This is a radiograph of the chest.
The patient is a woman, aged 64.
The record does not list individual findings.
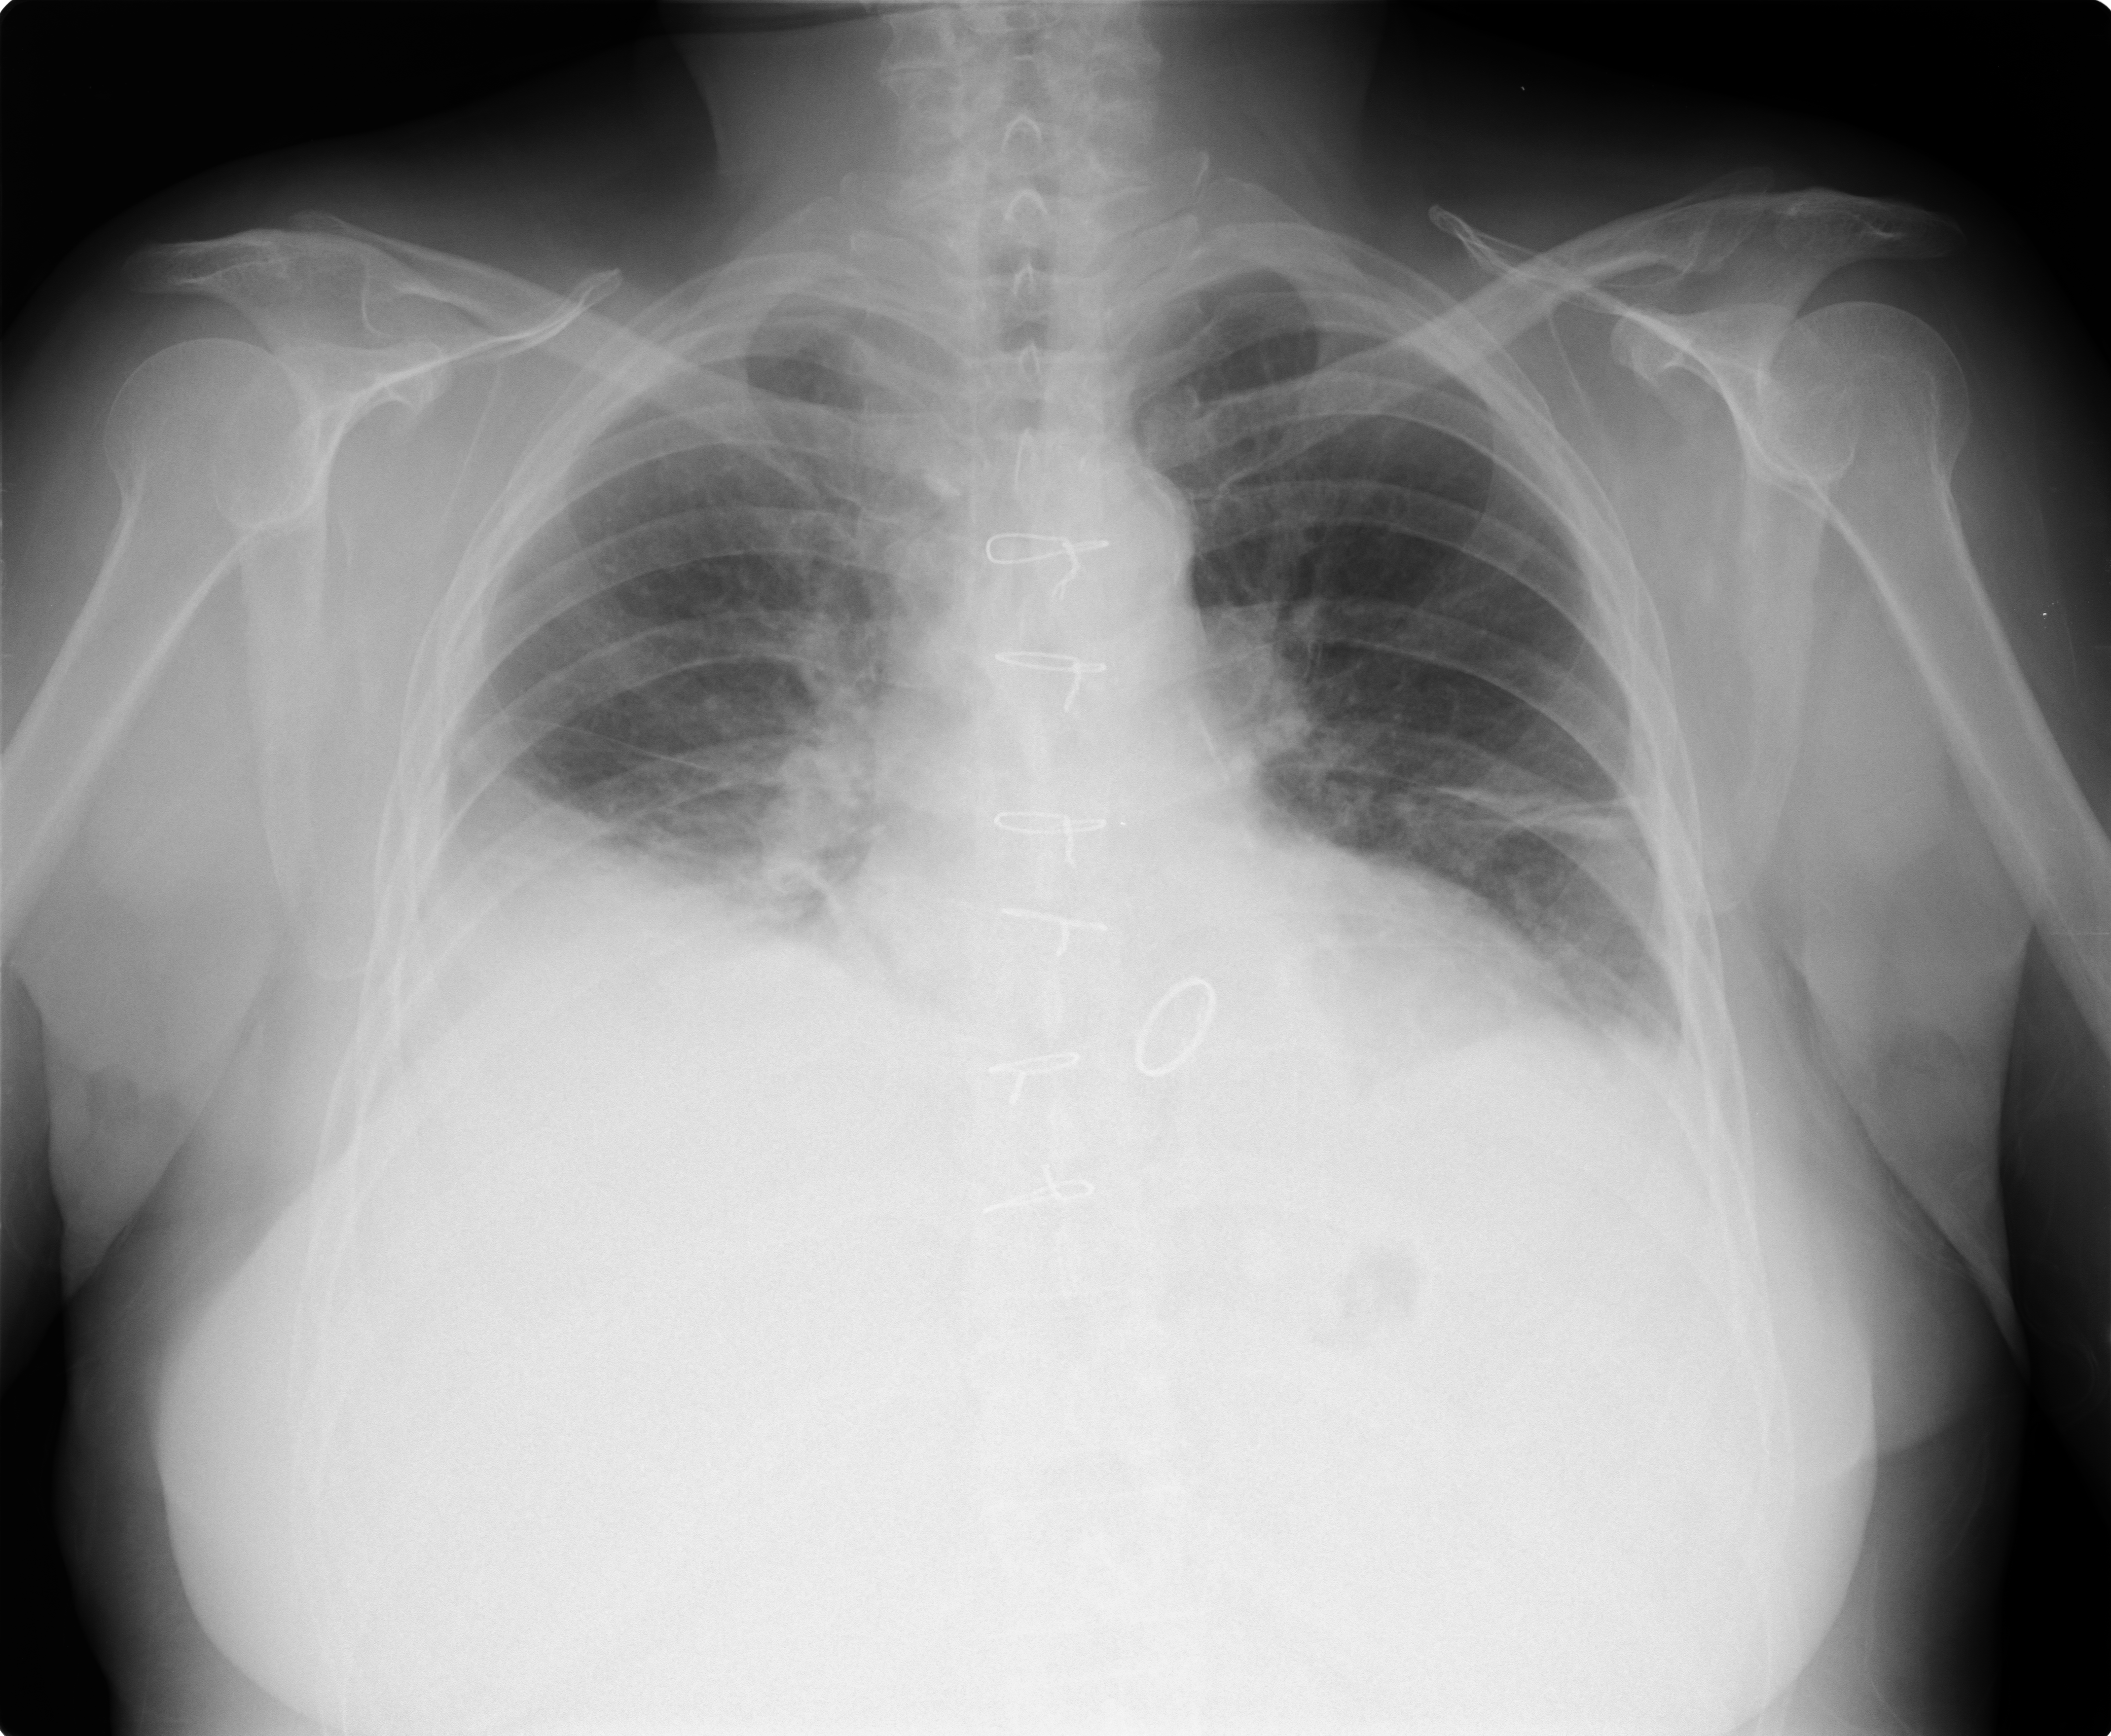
The patient's COVID-19 swab test came back positive.
On radiologist review, at least one radiological finding was present.